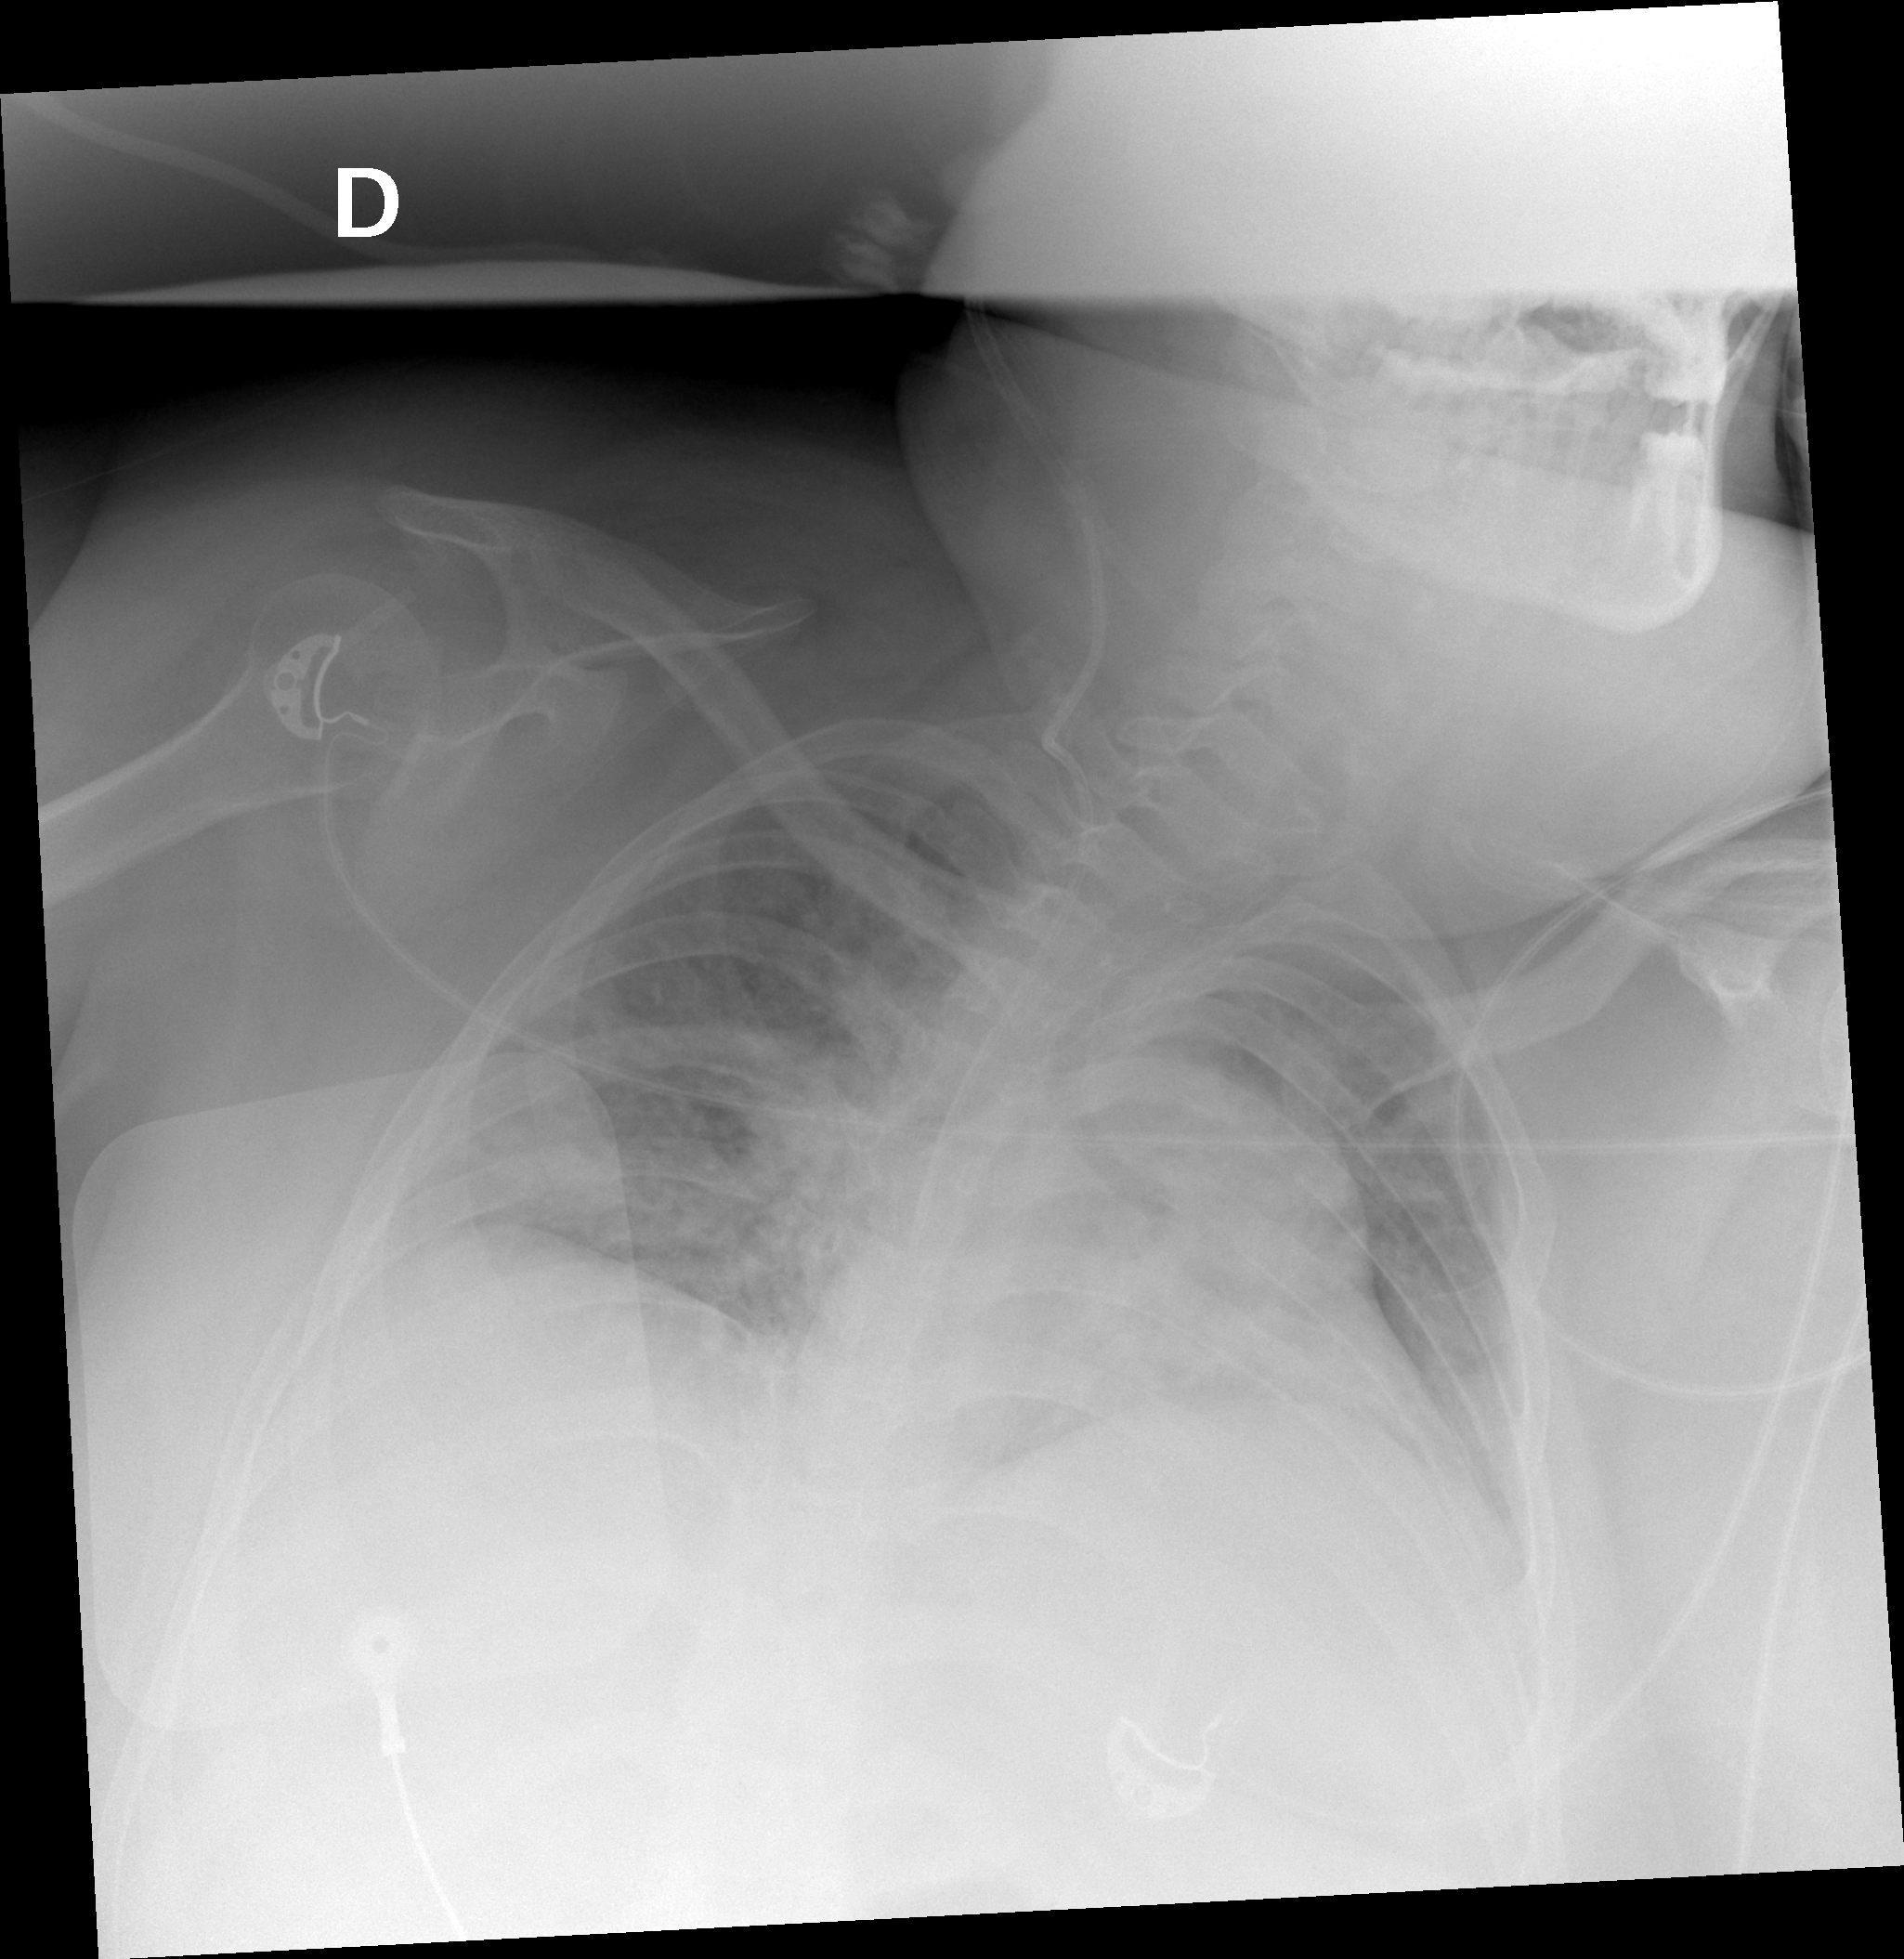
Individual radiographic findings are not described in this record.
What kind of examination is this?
Plain film of the chest, AP view.
Laboratory testing of a nasopharyngeal swab was negative for SARS-CoV-2.
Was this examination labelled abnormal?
Yes. An abnormal finding was recorded.